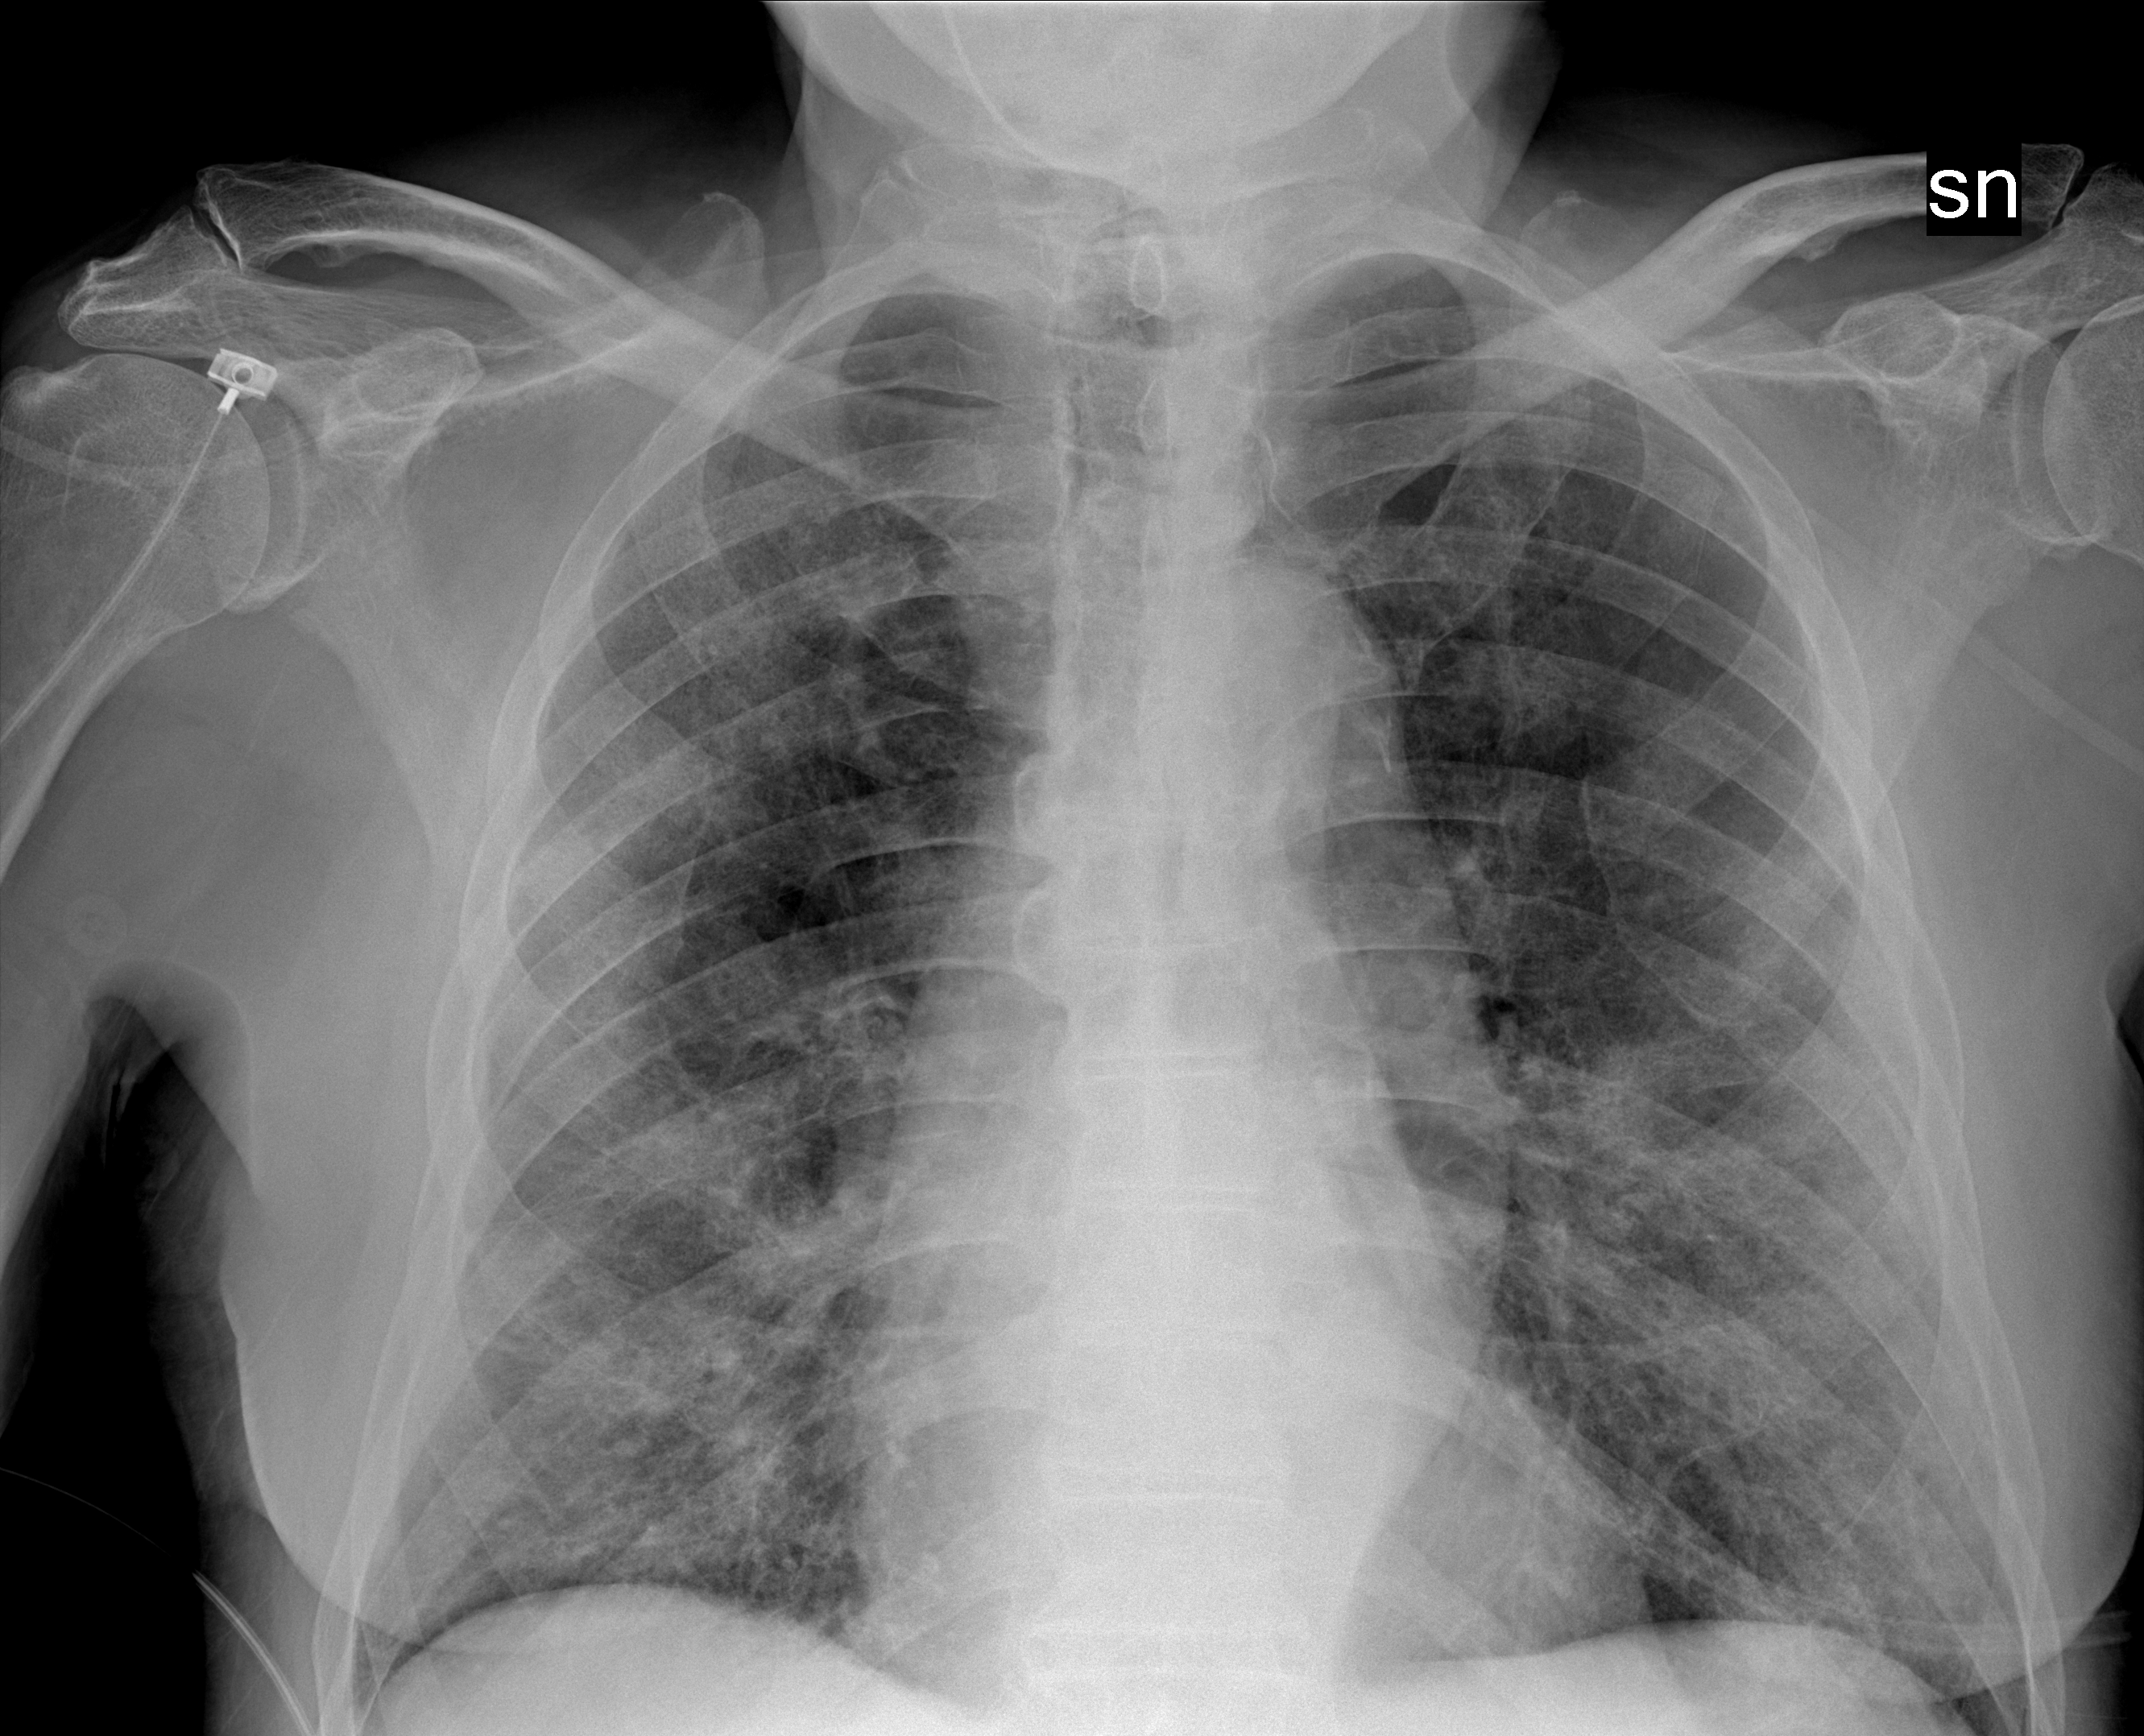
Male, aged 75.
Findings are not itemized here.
Chest X-ray, AP projection.
On radiologist review, at least one radiological finding was present.
The patient's COVID-19 swab test came back positive.